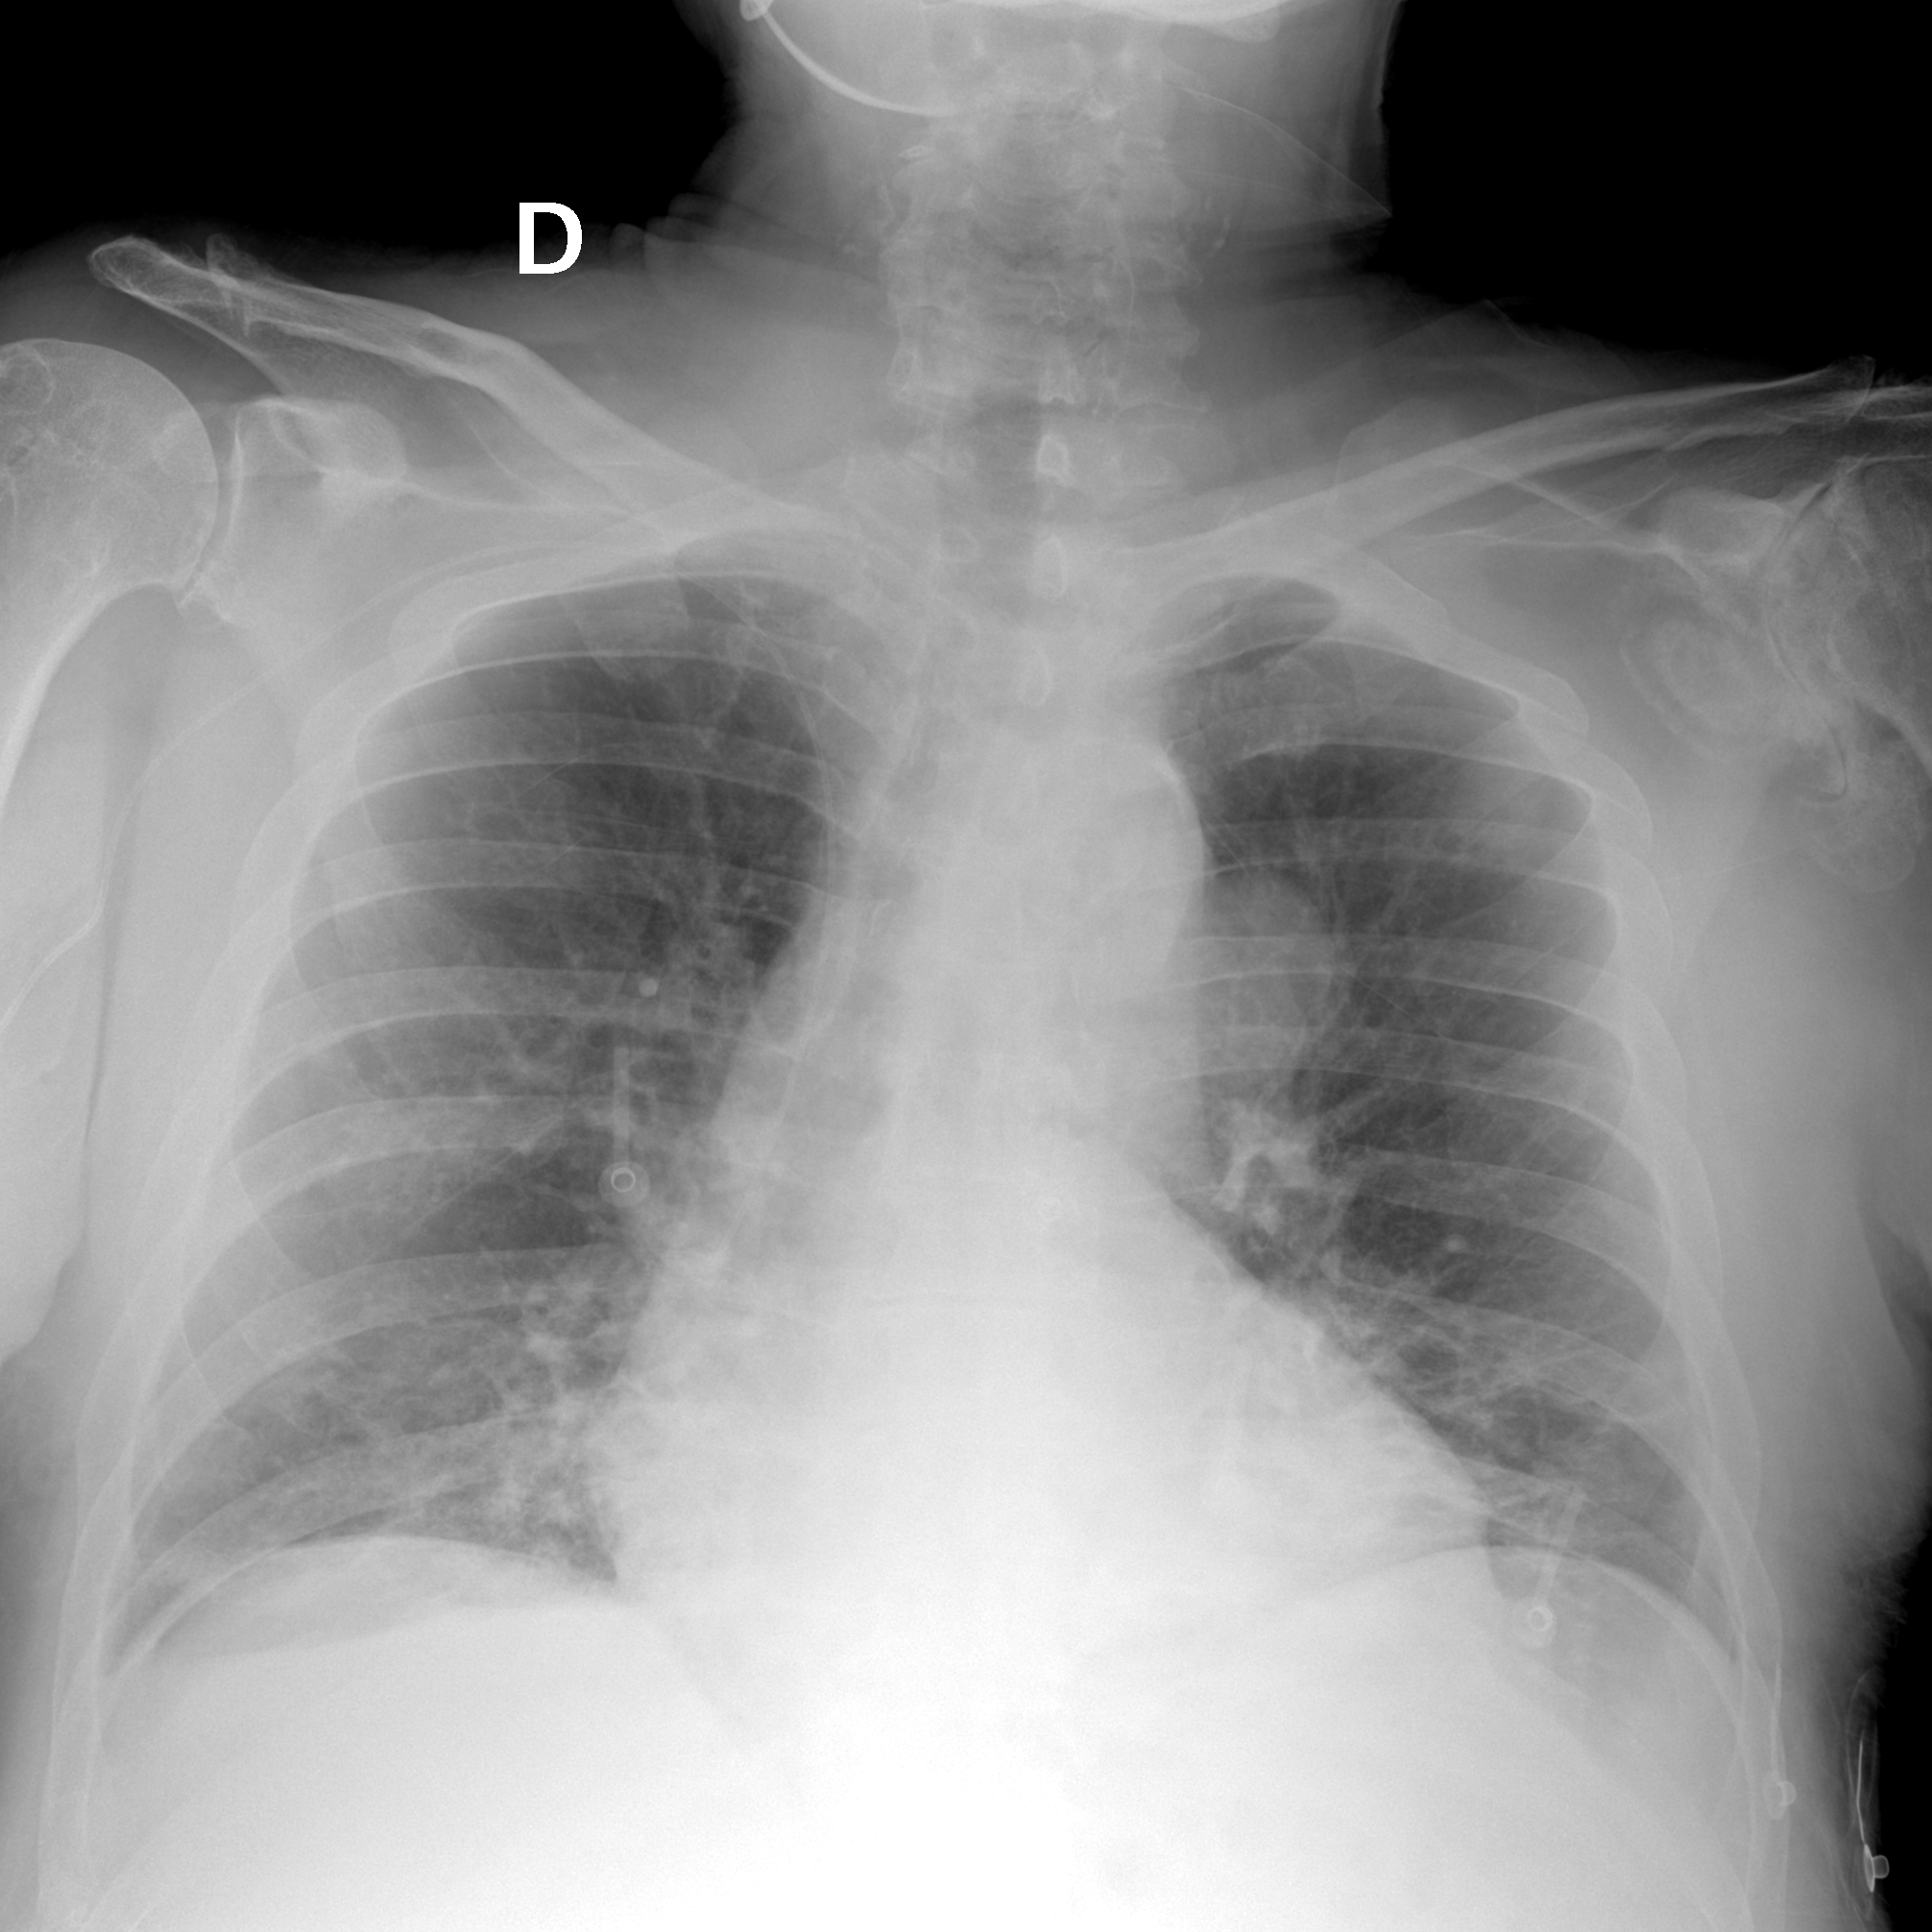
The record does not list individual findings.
Chest X-ray, anteroposterior (AP) projection.
SARS-CoV-2 swab:
Positive.